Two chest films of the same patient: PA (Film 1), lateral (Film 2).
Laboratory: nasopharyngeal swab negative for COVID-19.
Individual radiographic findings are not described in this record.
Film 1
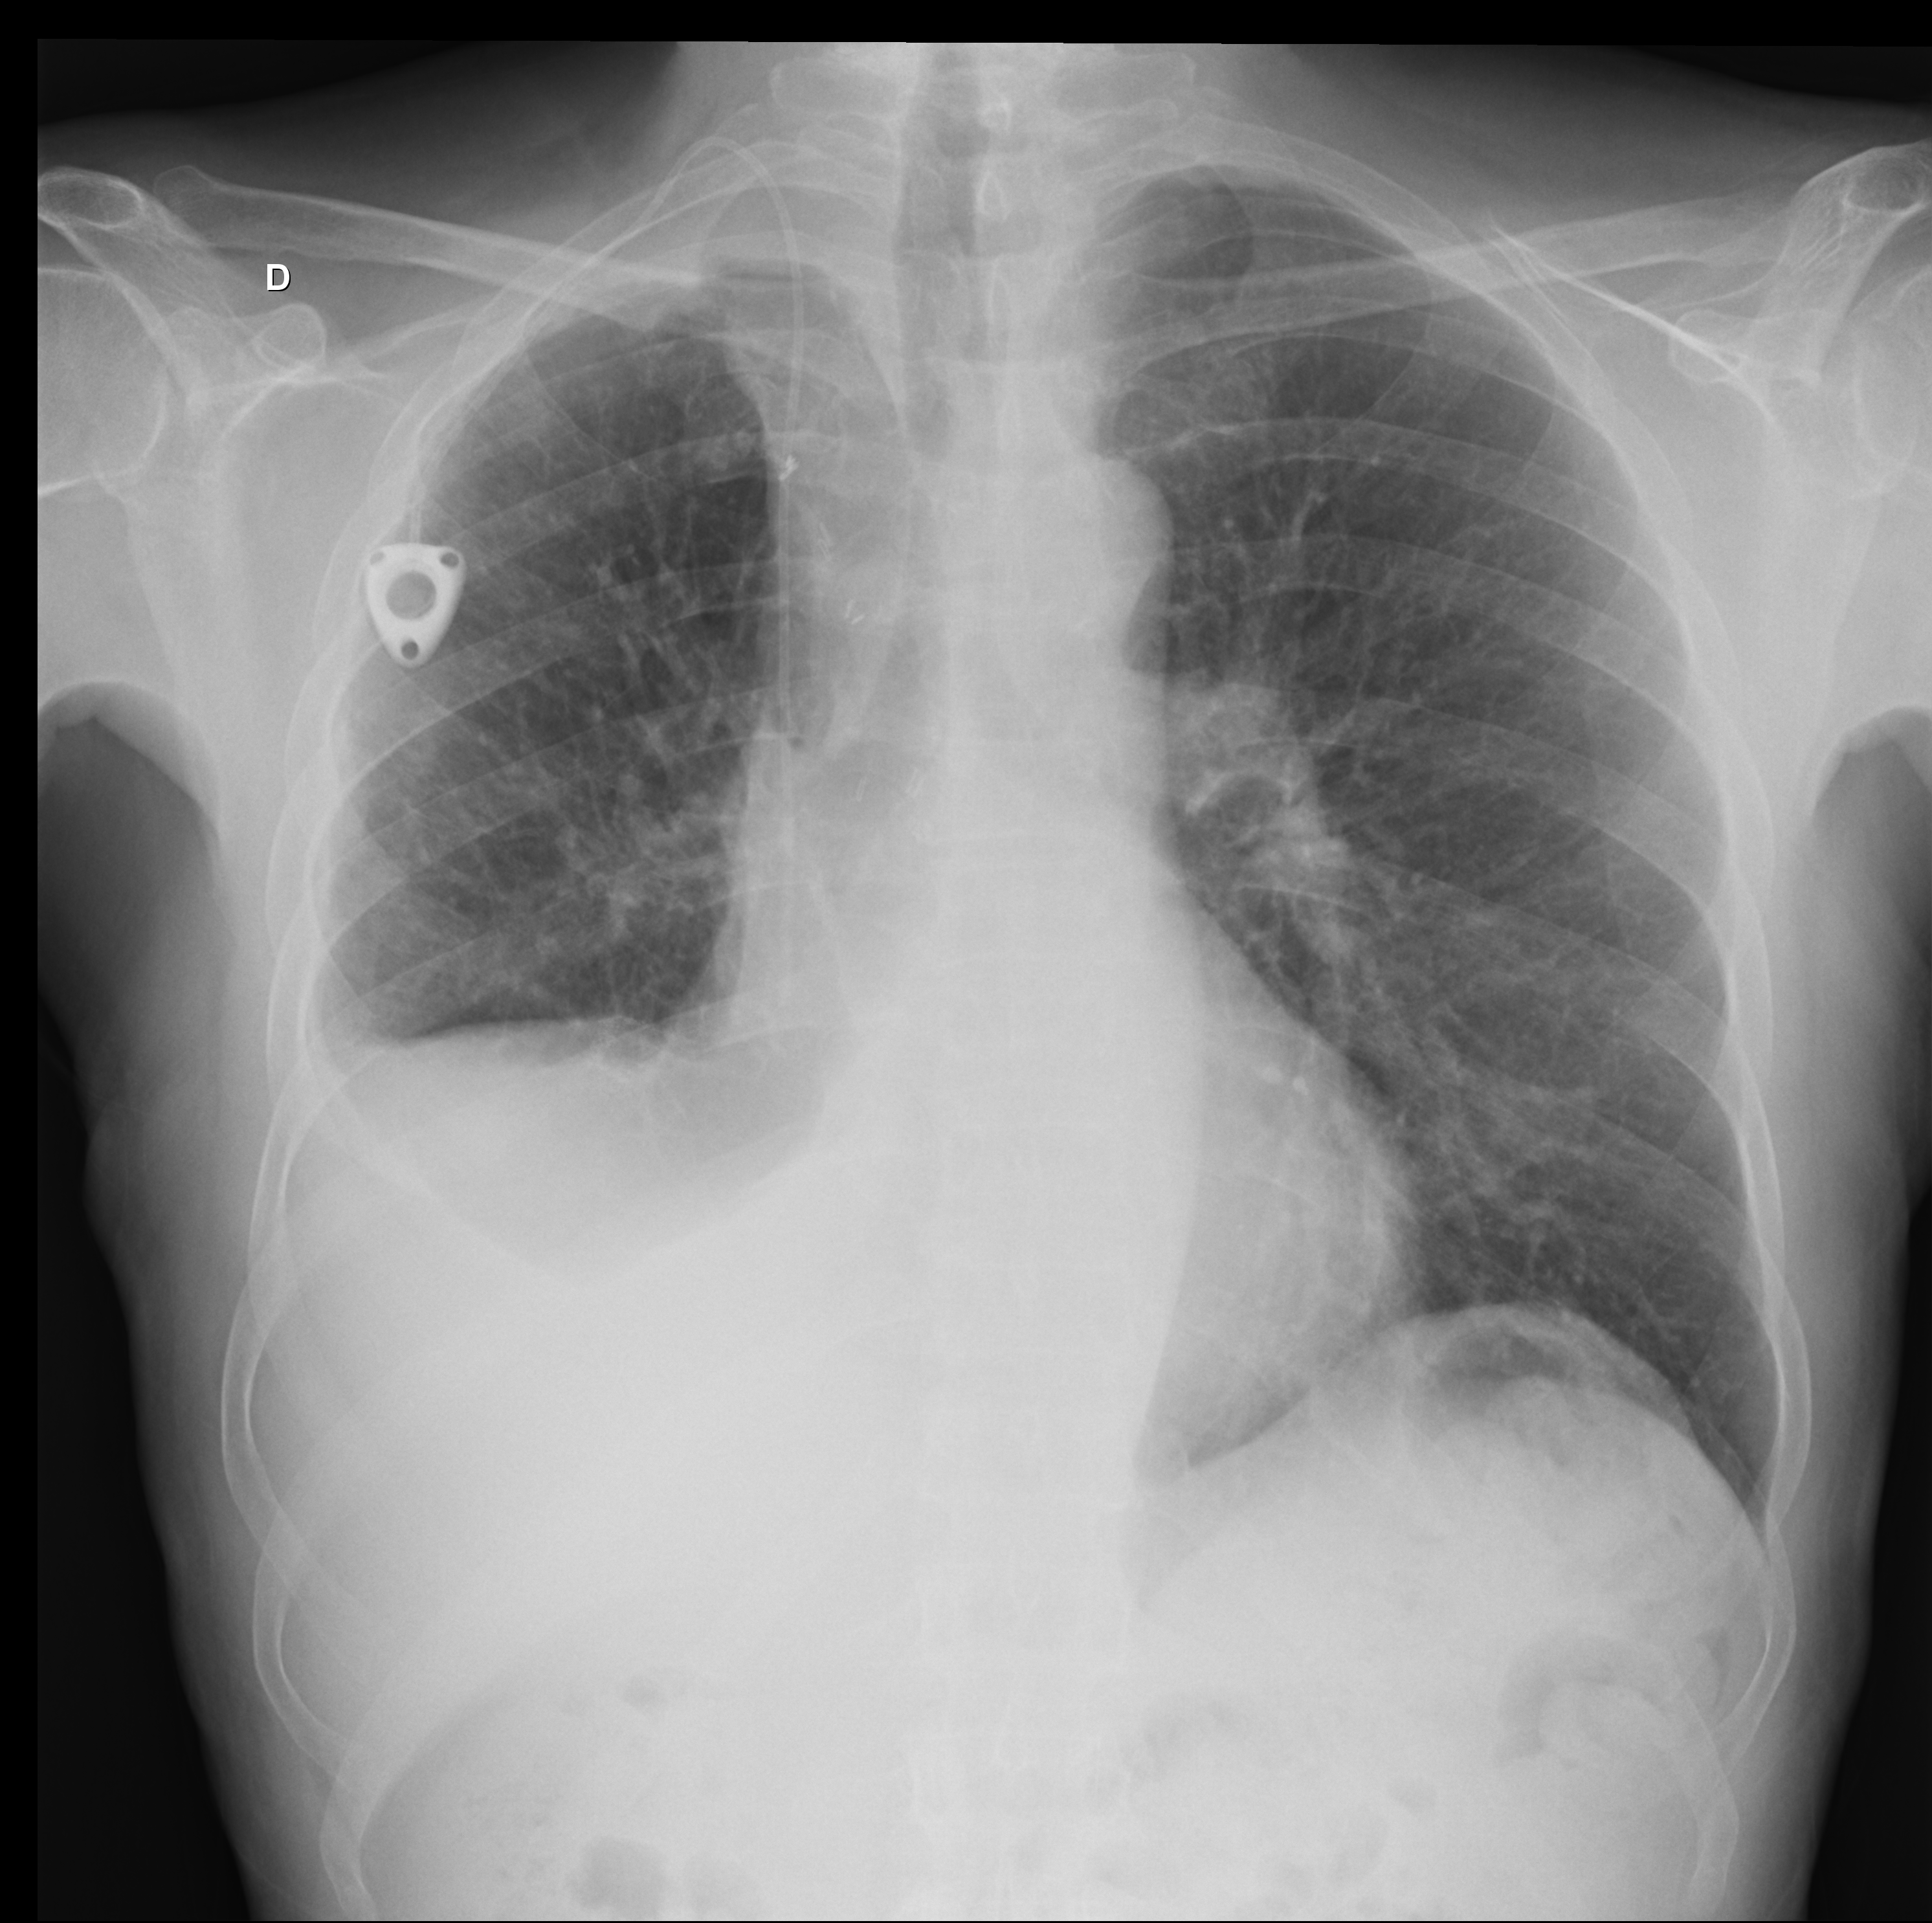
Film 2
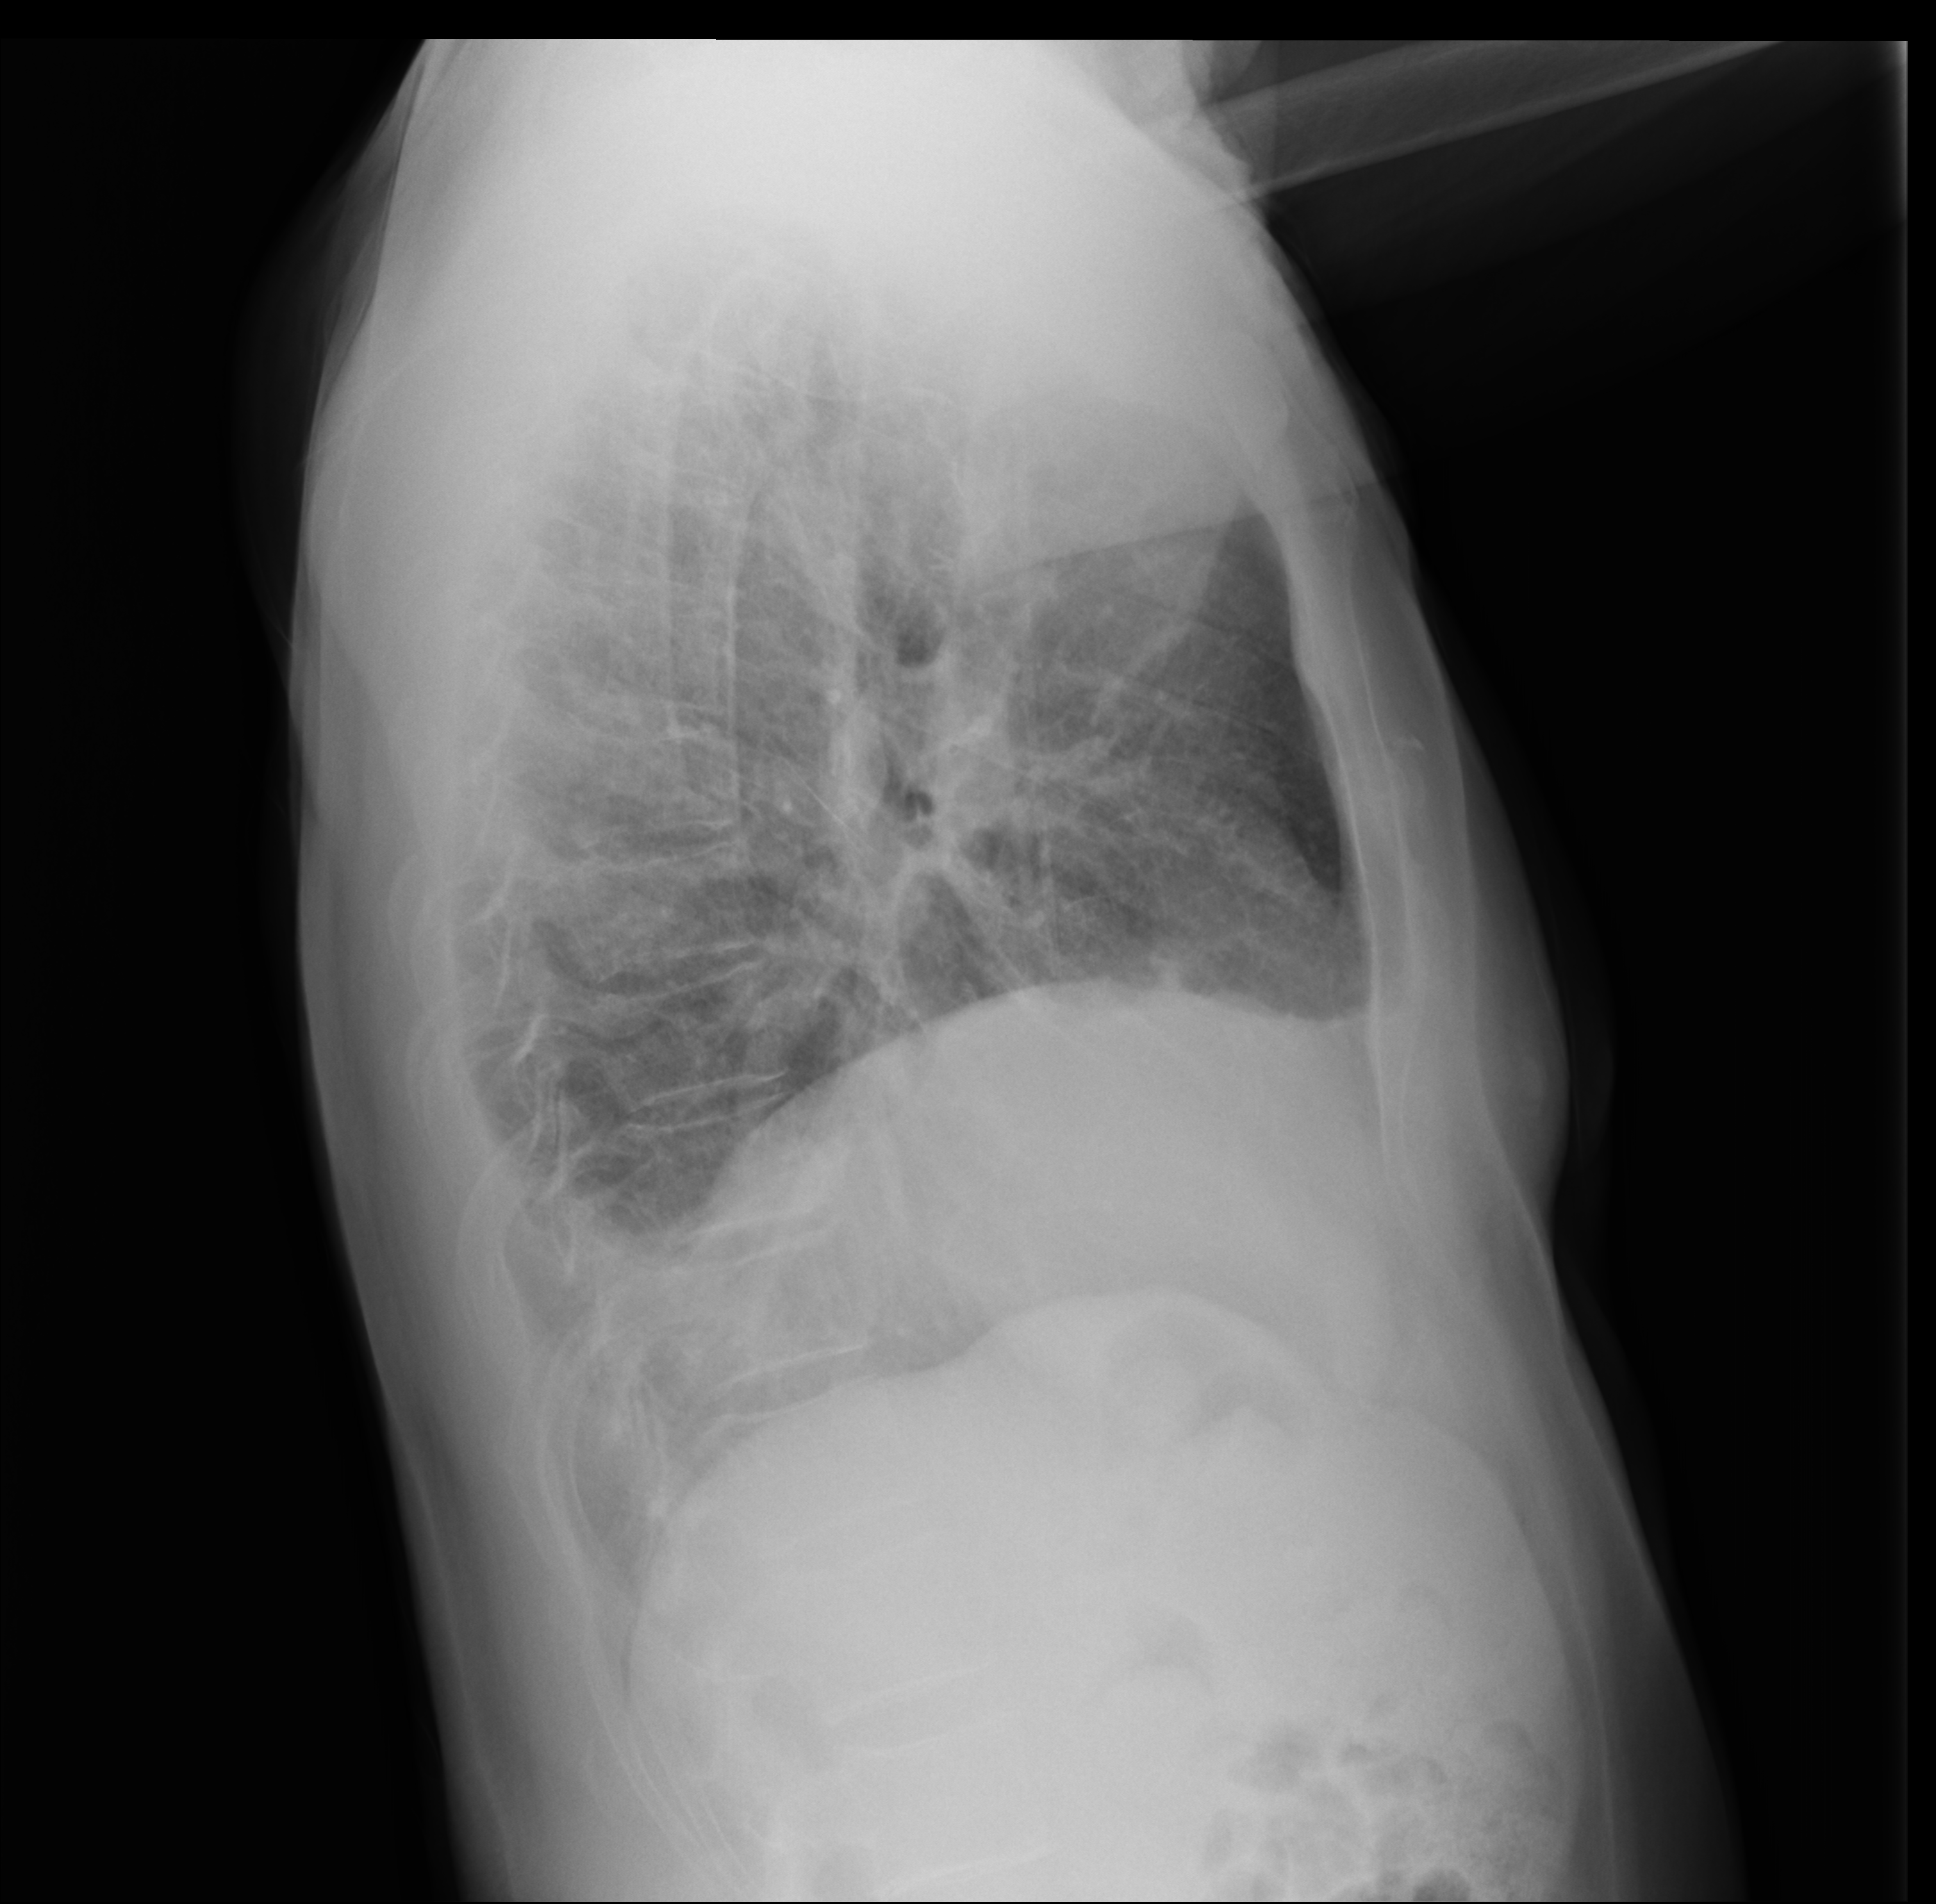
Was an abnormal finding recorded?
Yes. An abnormal finding was recorded.